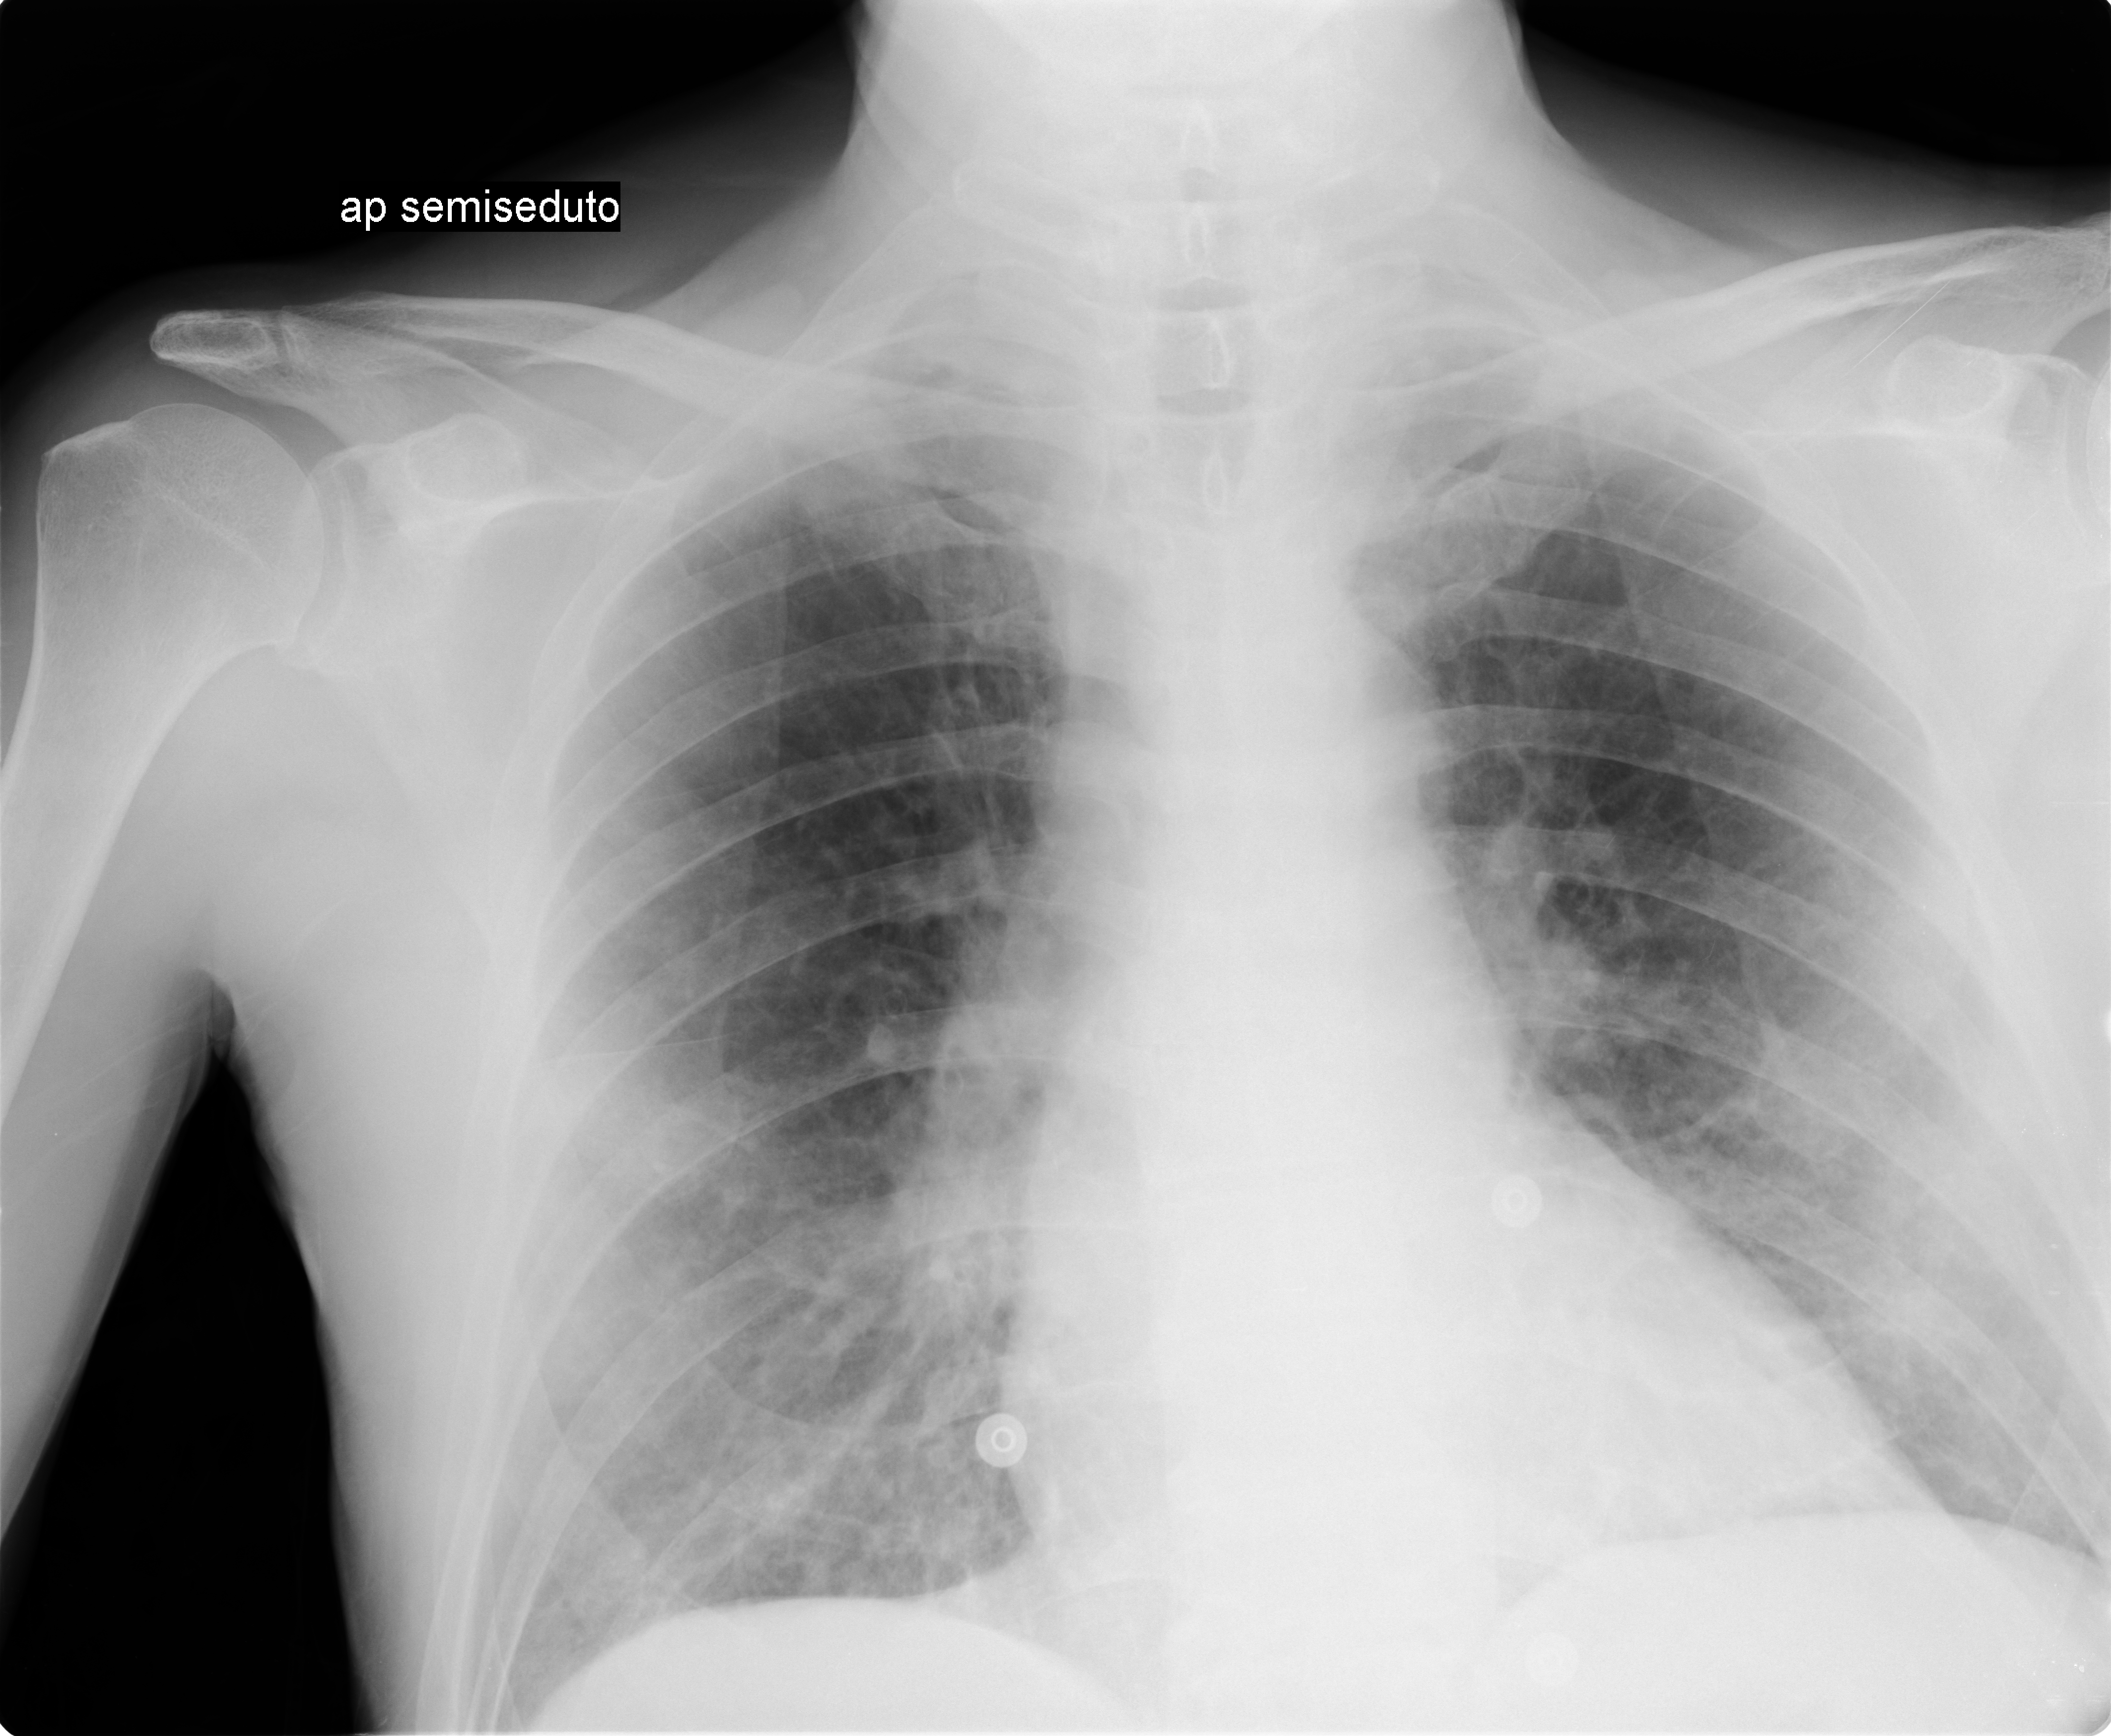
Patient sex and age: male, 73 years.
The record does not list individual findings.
Chest X-ray.
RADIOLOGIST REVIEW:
Abnormal (finding recorded).
LABORATORY (SARS-CoV-2, nasopharyngeal swab):
Positive (virus detected).